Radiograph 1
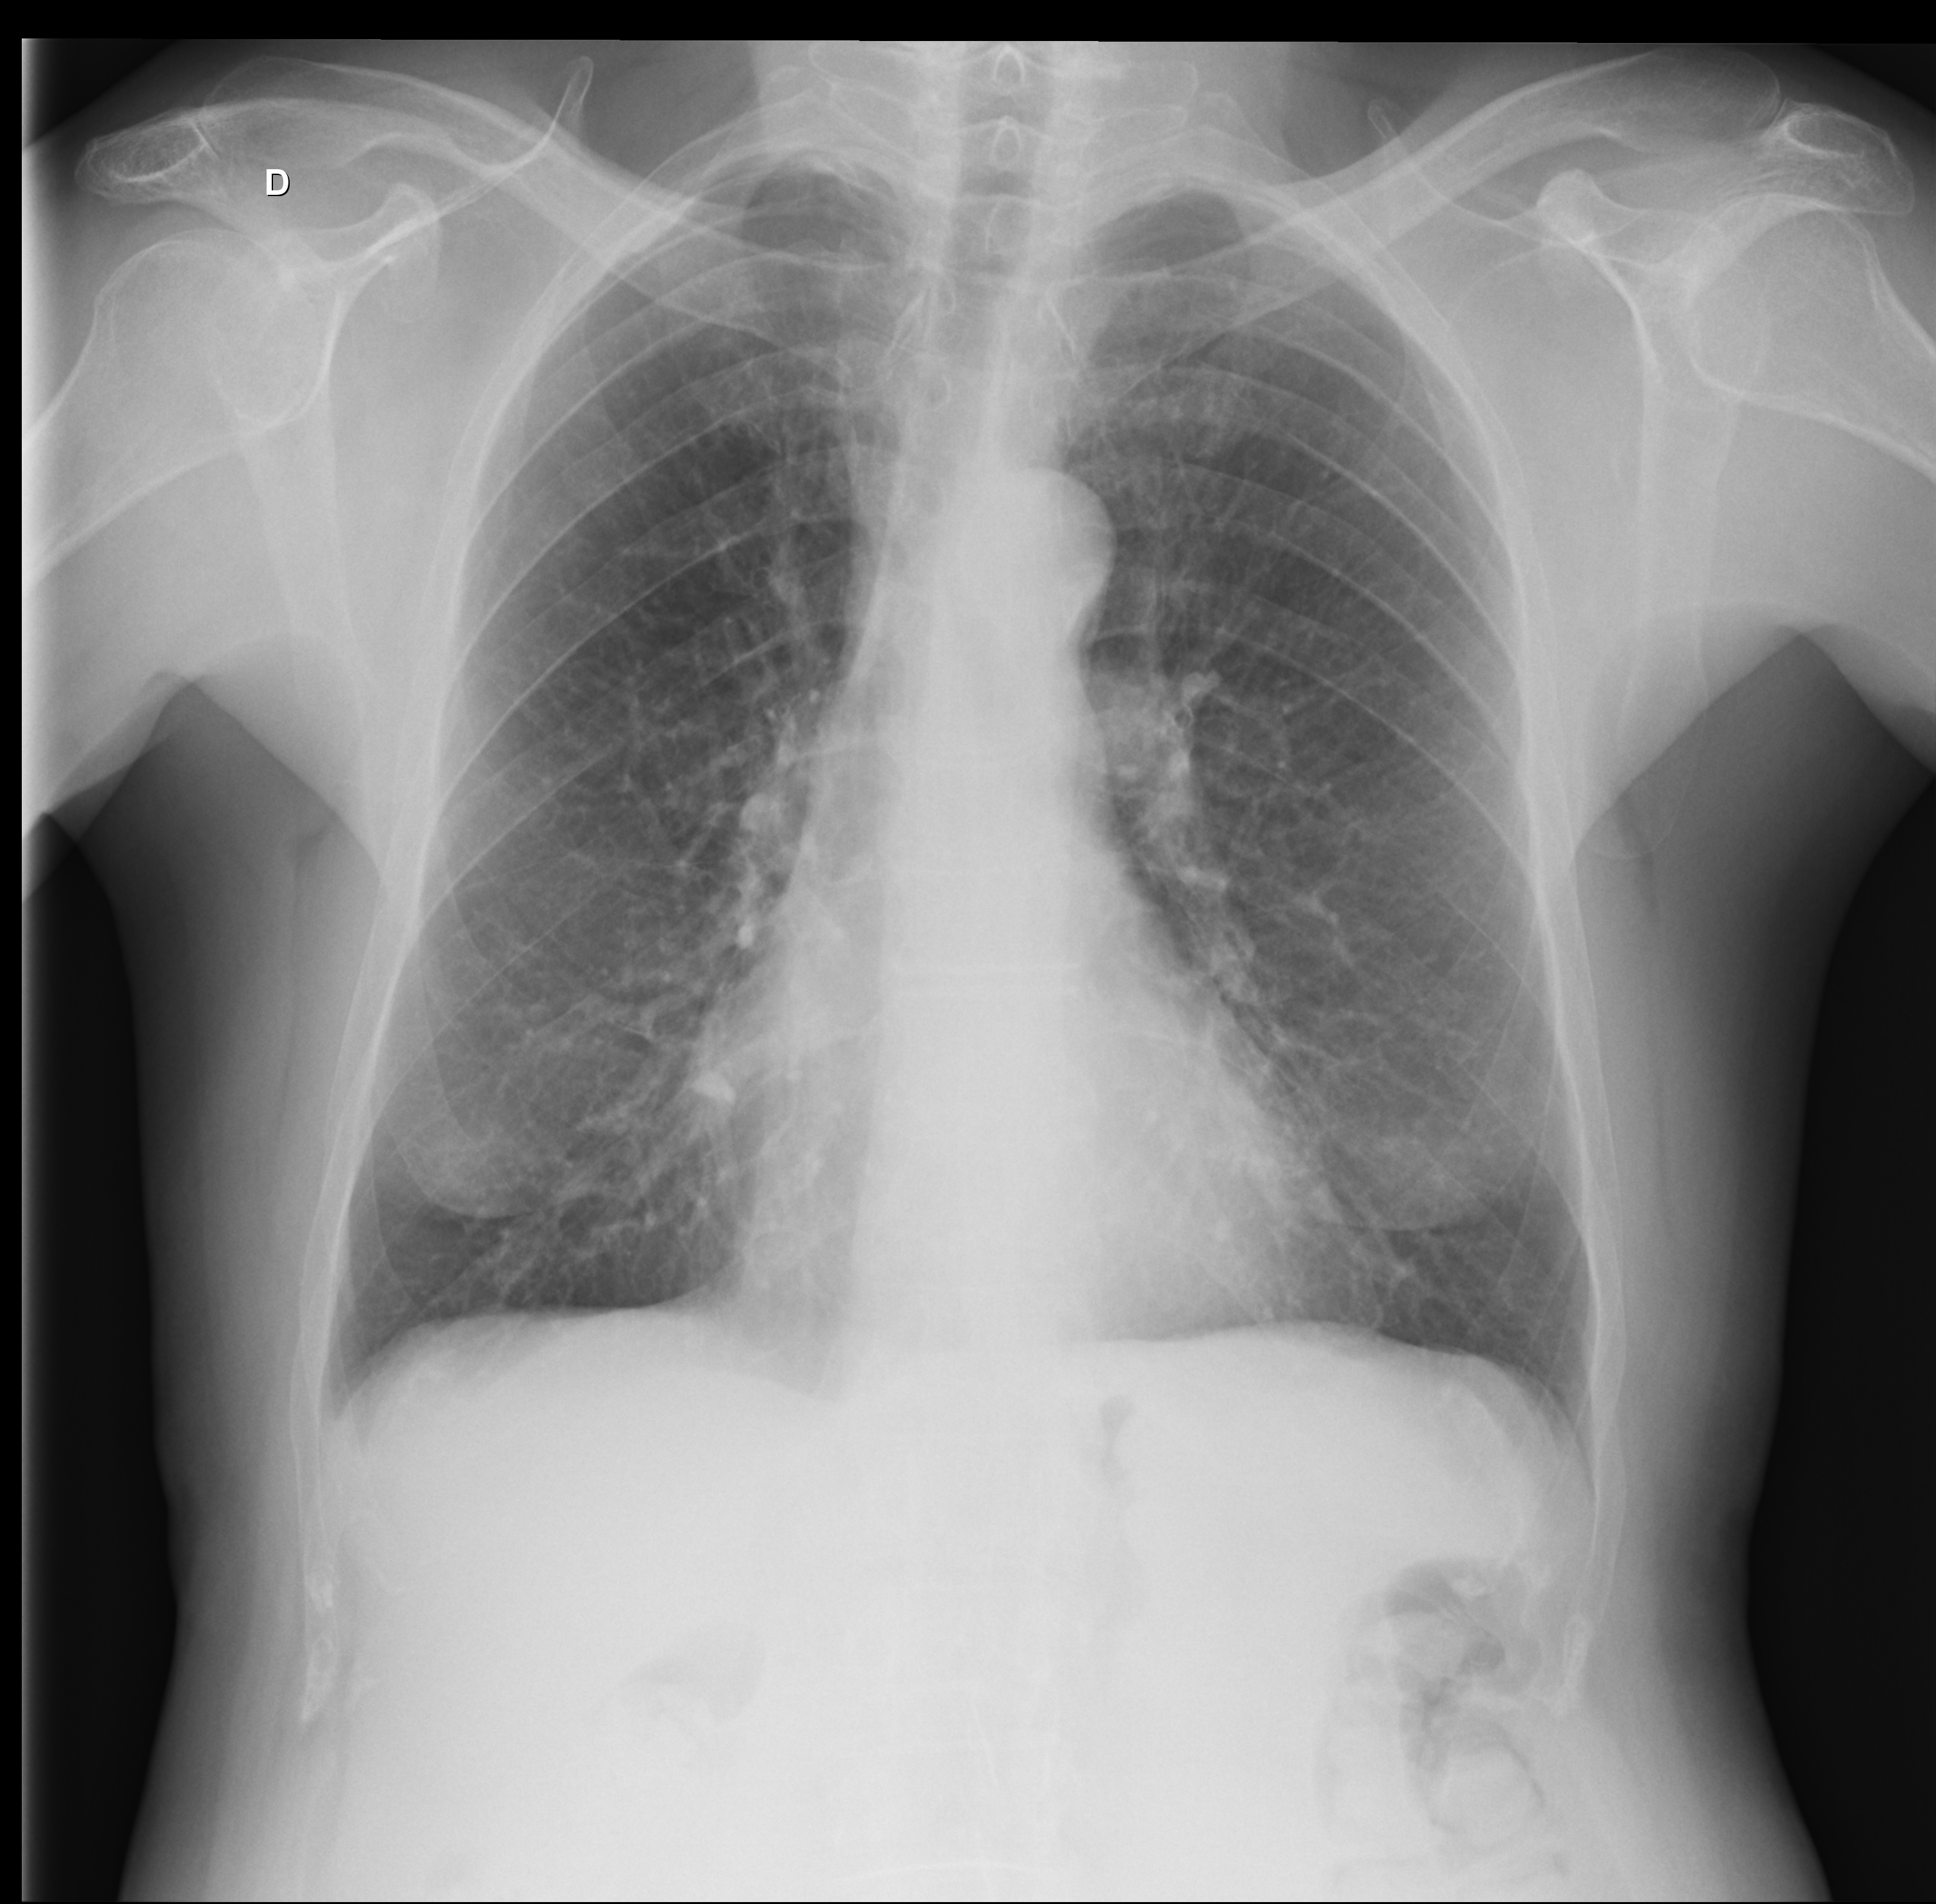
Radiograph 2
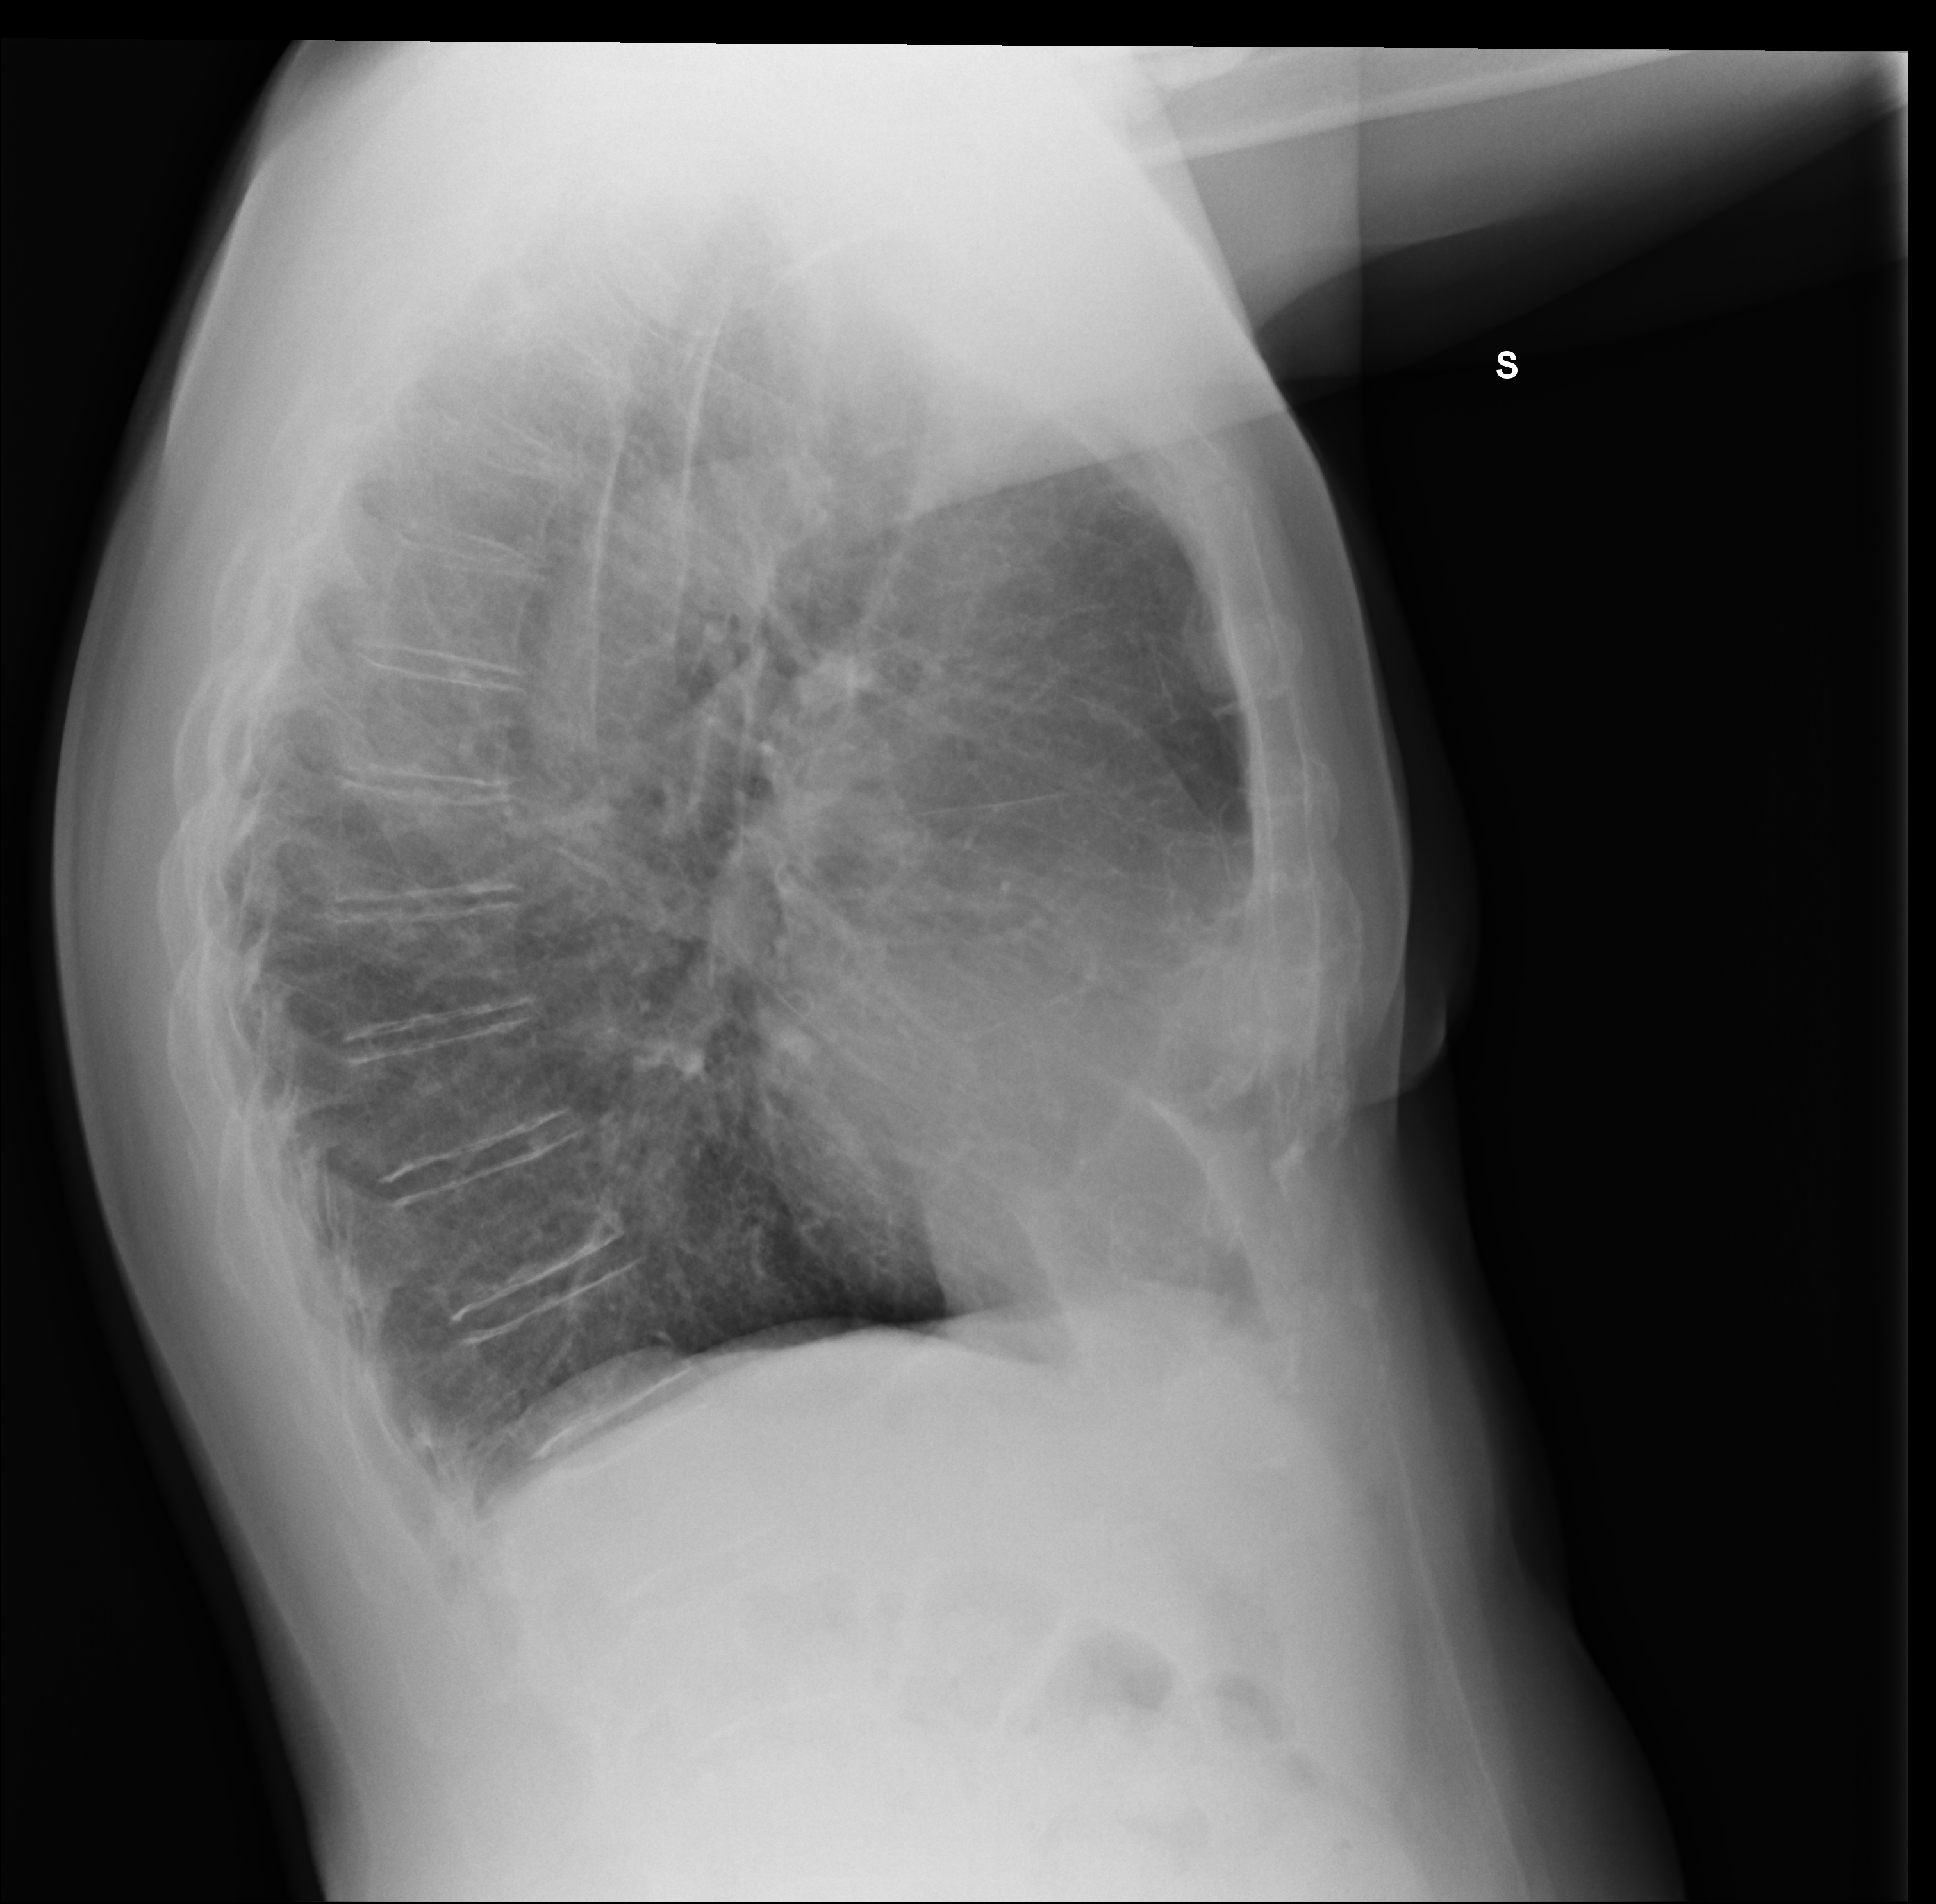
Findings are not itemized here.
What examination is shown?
Chest radiographs from one examination: PA (Radiograph 1), lateral (Radiograph 2).
The patient's COVID-19 swab test came back negative.
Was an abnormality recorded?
No. According to the record, there is no apparent lung pathology.